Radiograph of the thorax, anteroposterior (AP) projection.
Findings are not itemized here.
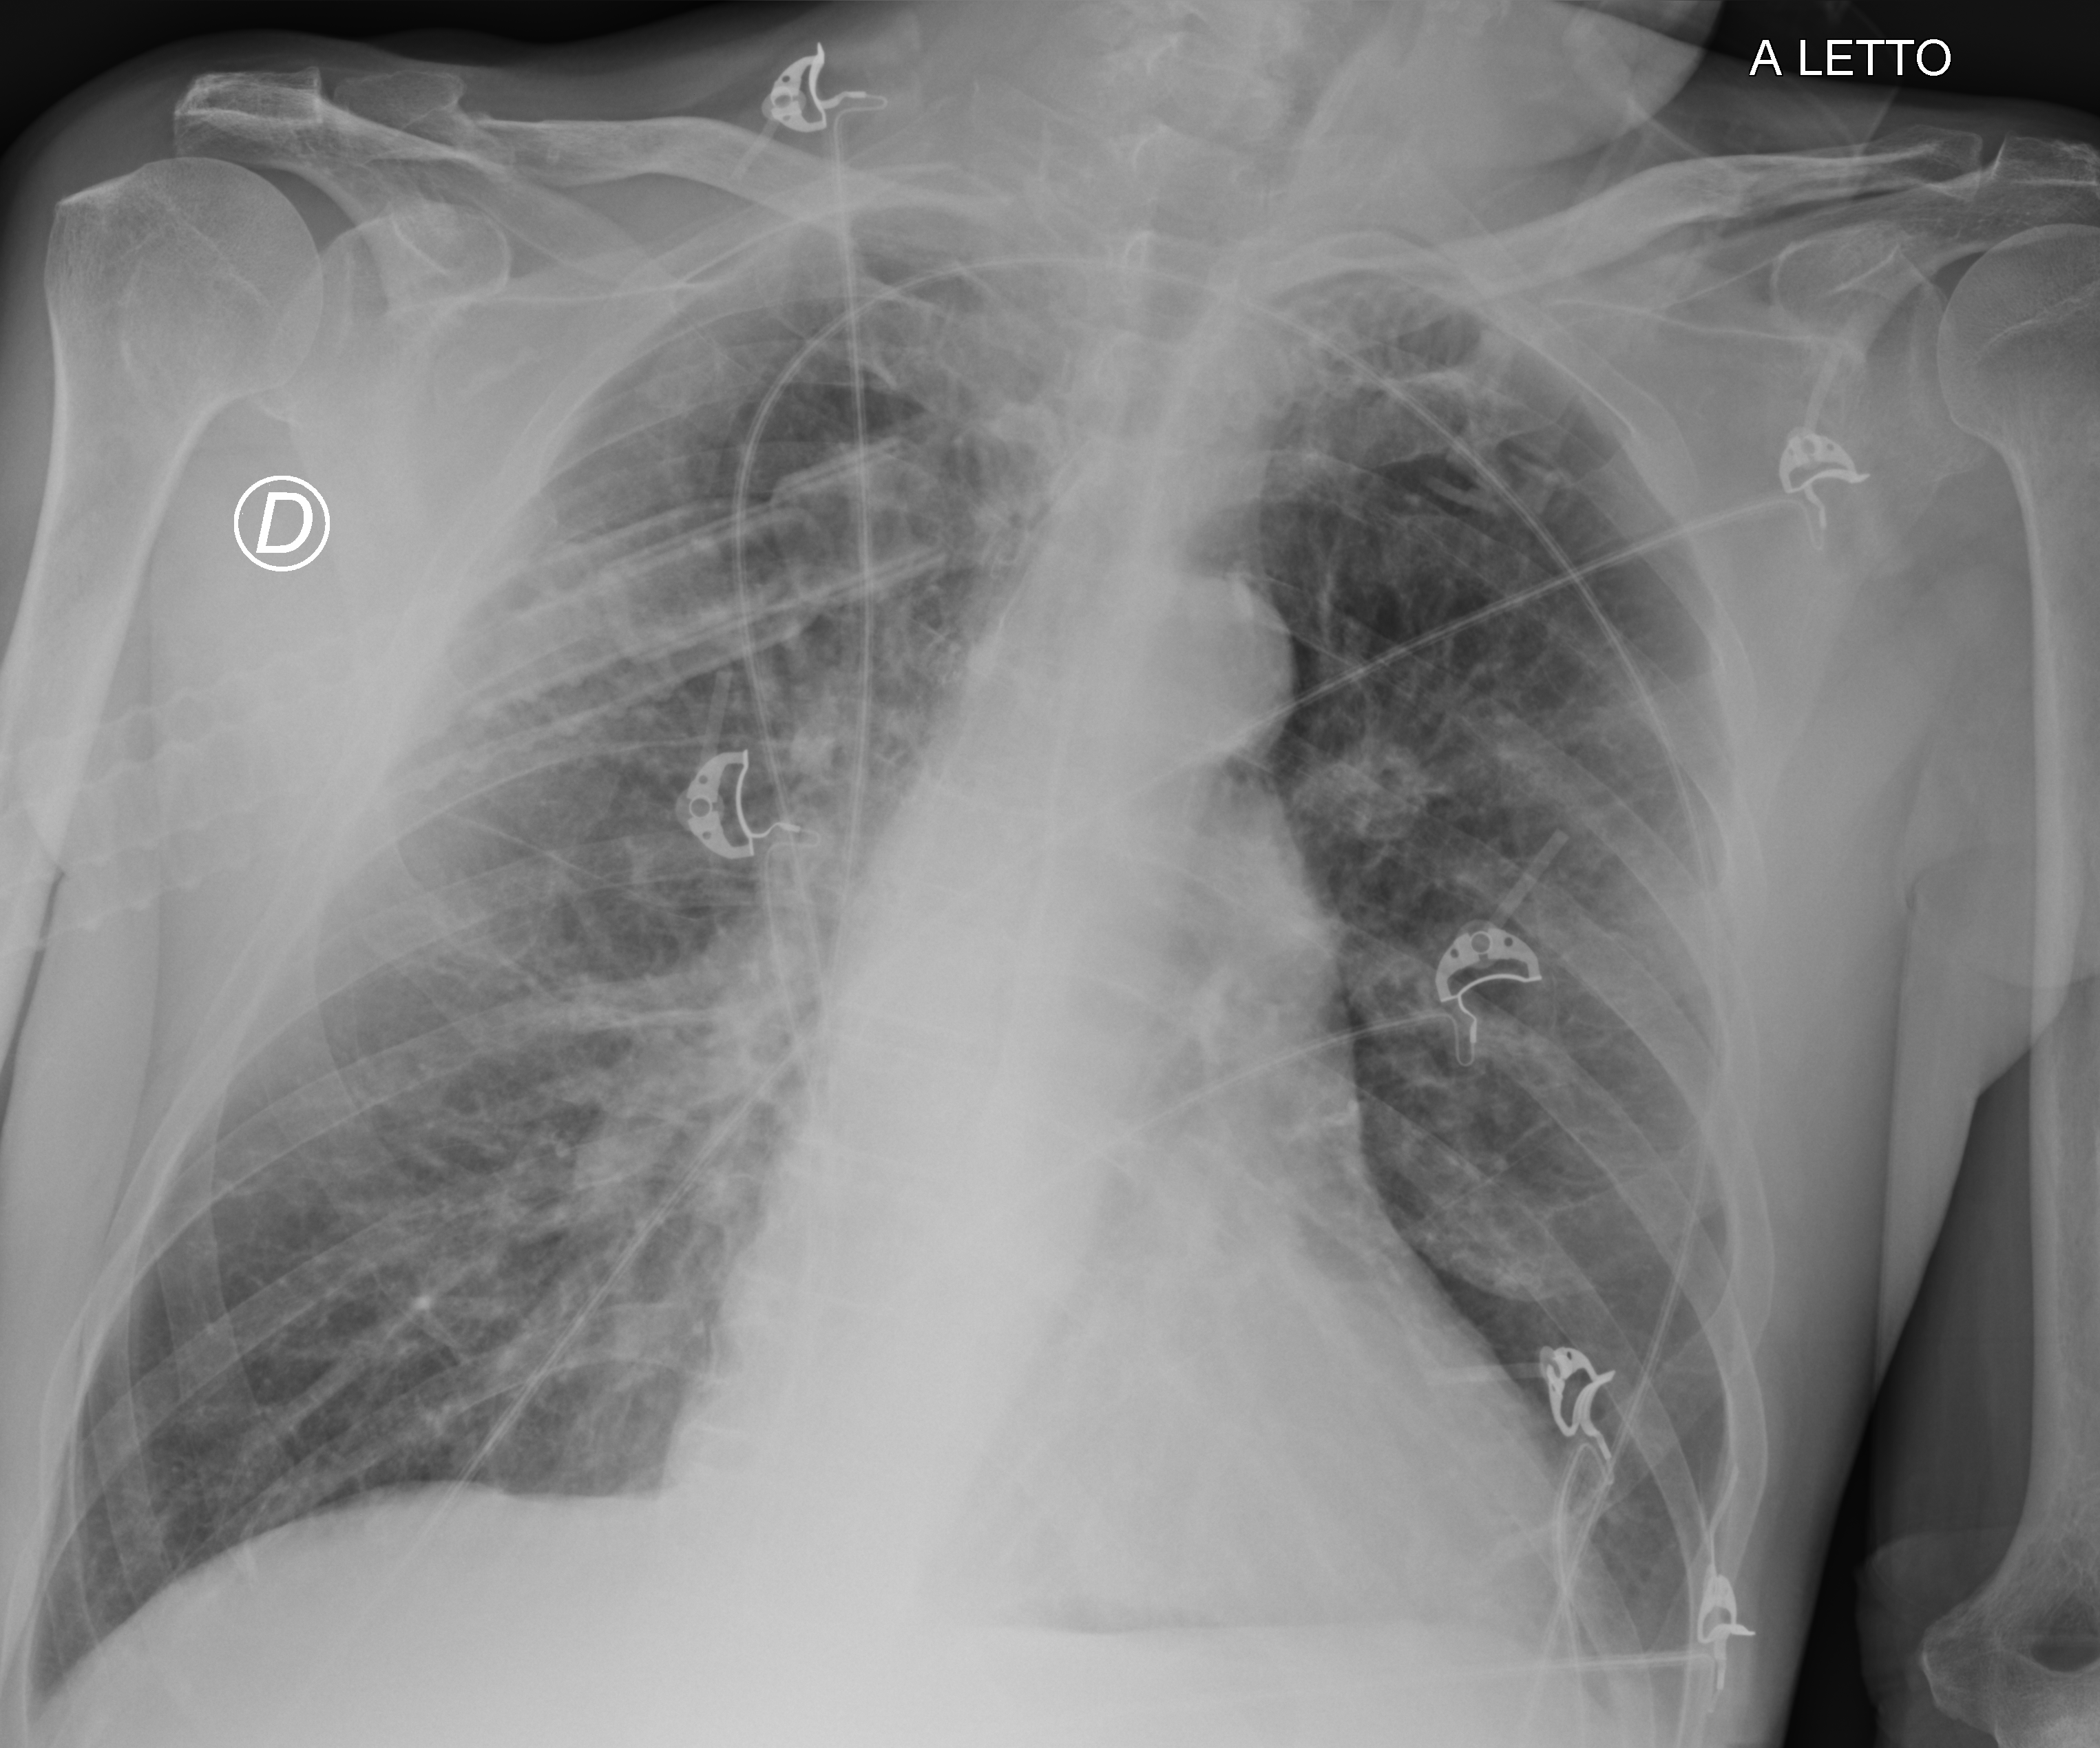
The patient's COVID-19 swab test came back negative.
A radiological abnormality was recorded.